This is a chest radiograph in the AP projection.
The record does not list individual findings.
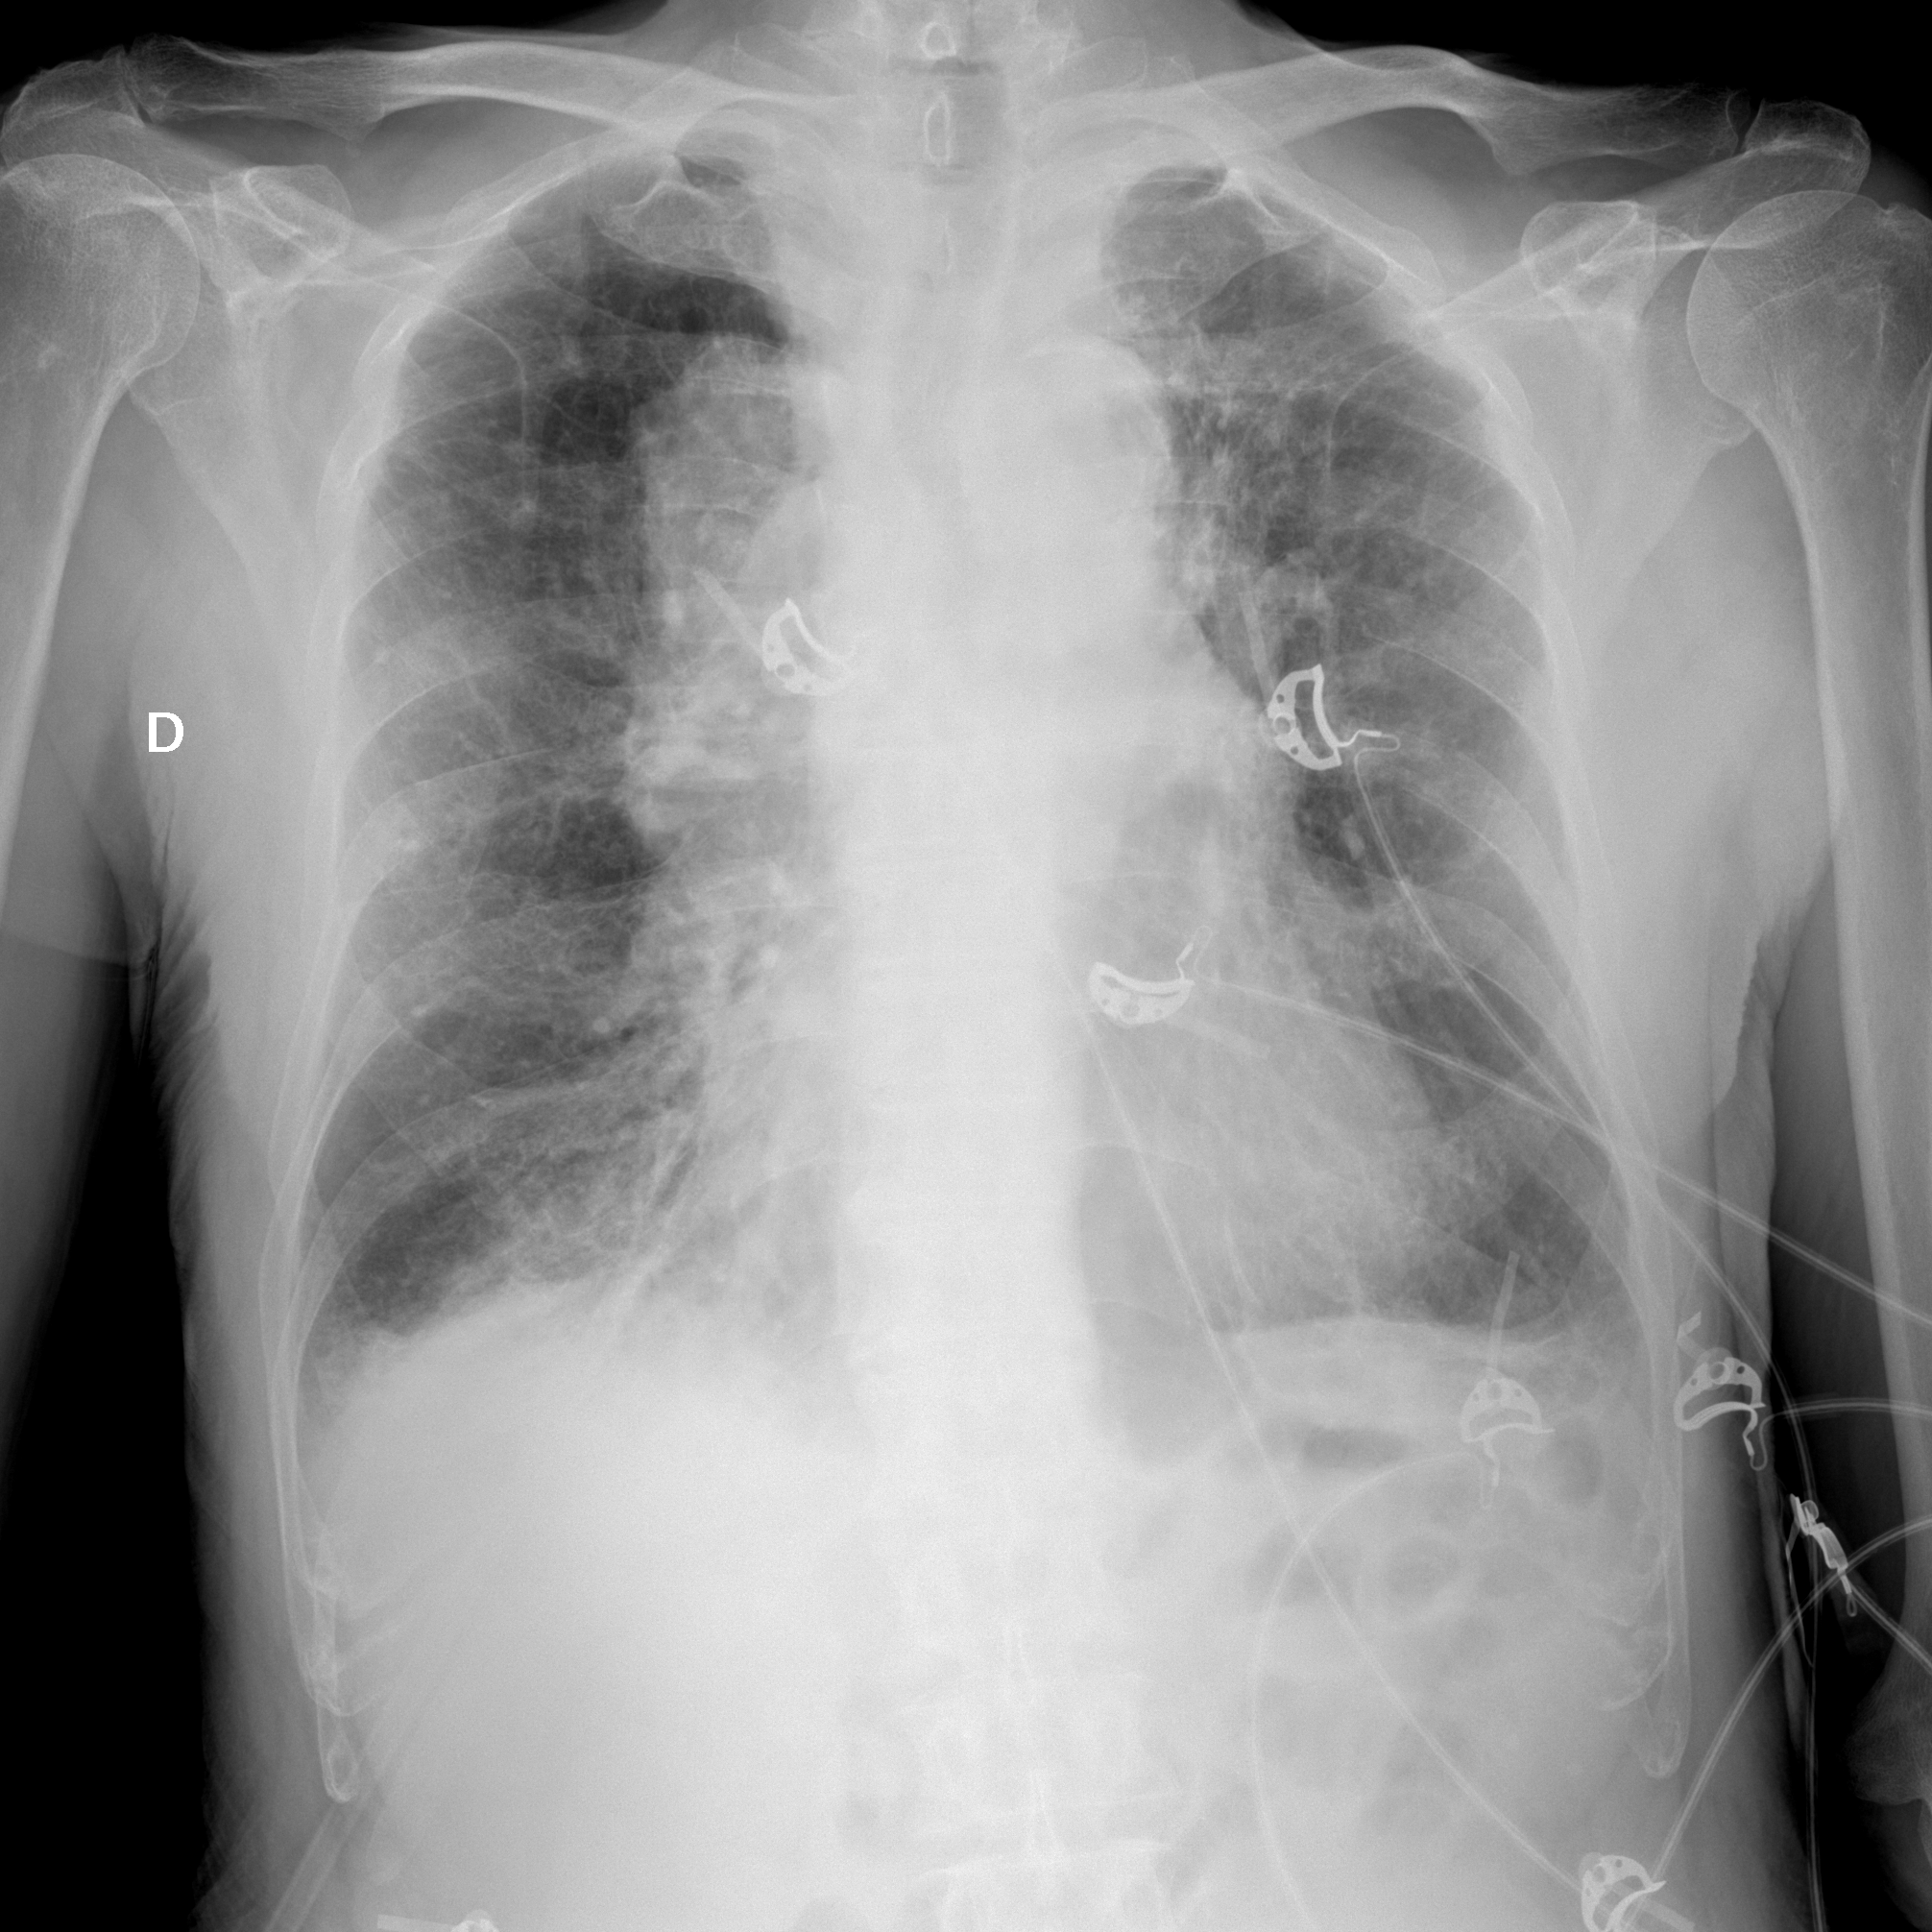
{"covid19_swab": "positive"}